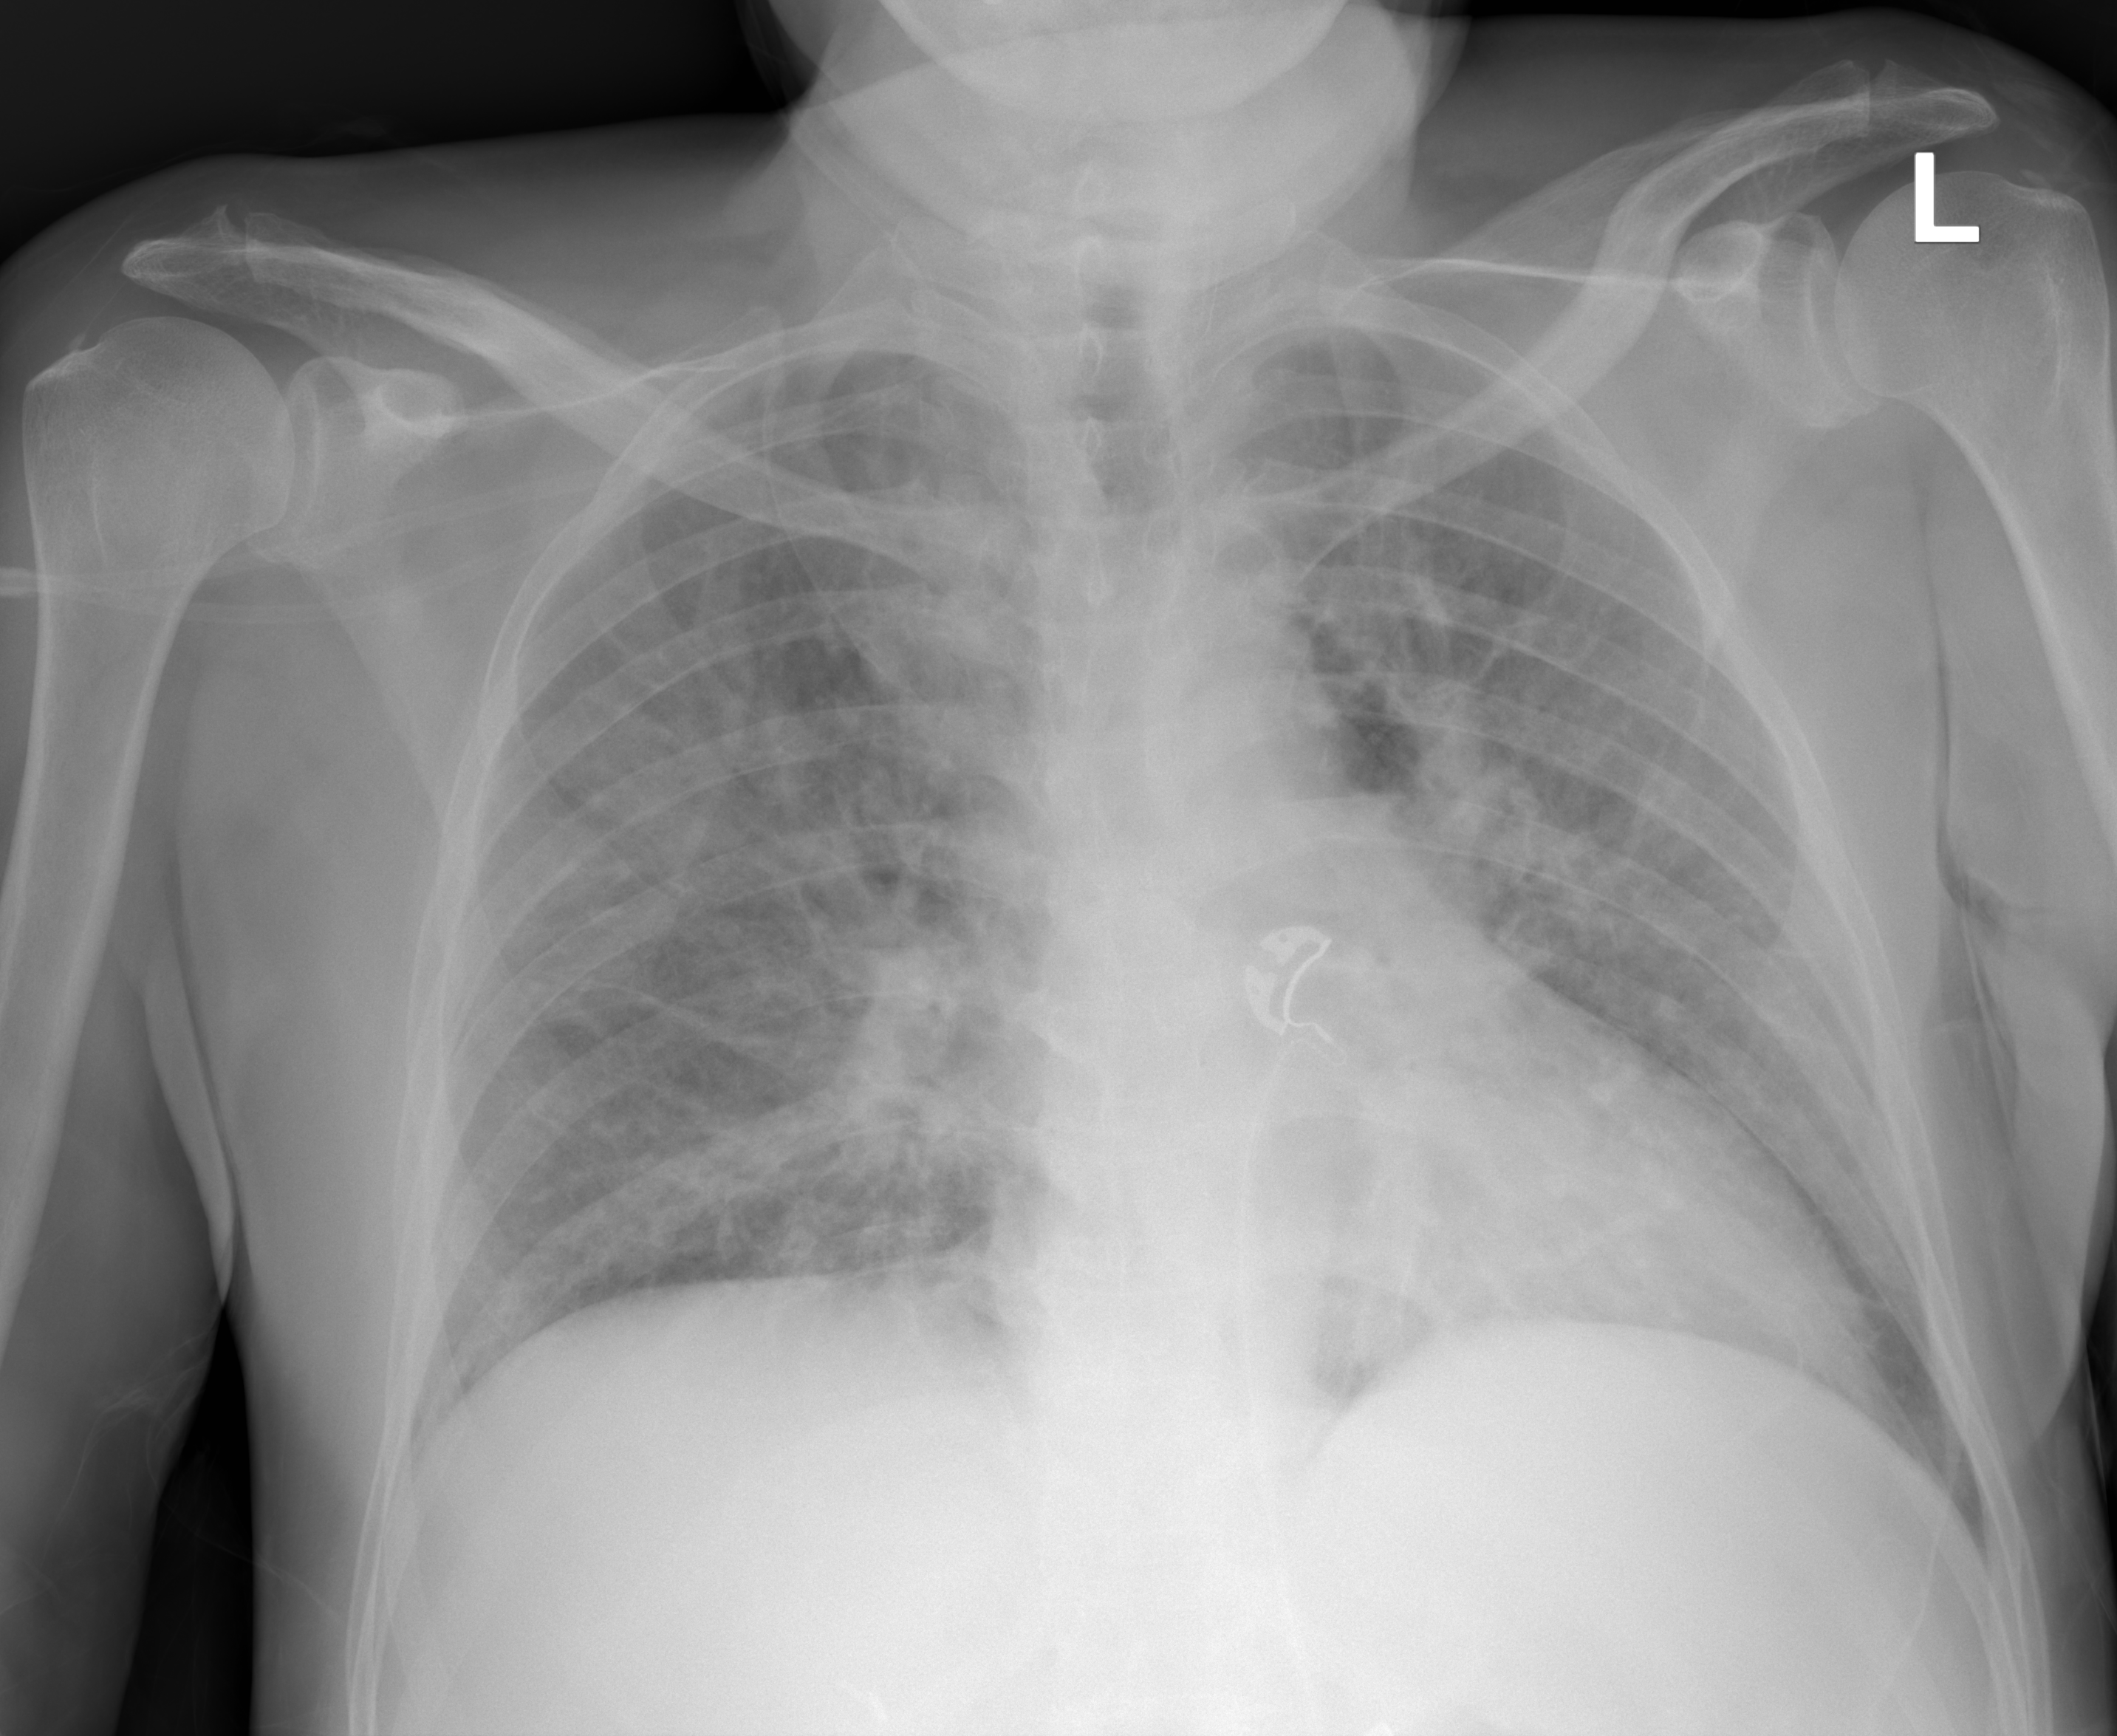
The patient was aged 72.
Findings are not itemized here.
{
  "exam": "chest X-ray",
  "projection": "anteroposterior (AP)",
  "sex": "male",
  "covid19_swab": "positive (virus detected)",
  "recorded_assessment": "radiological finding recorded"
}